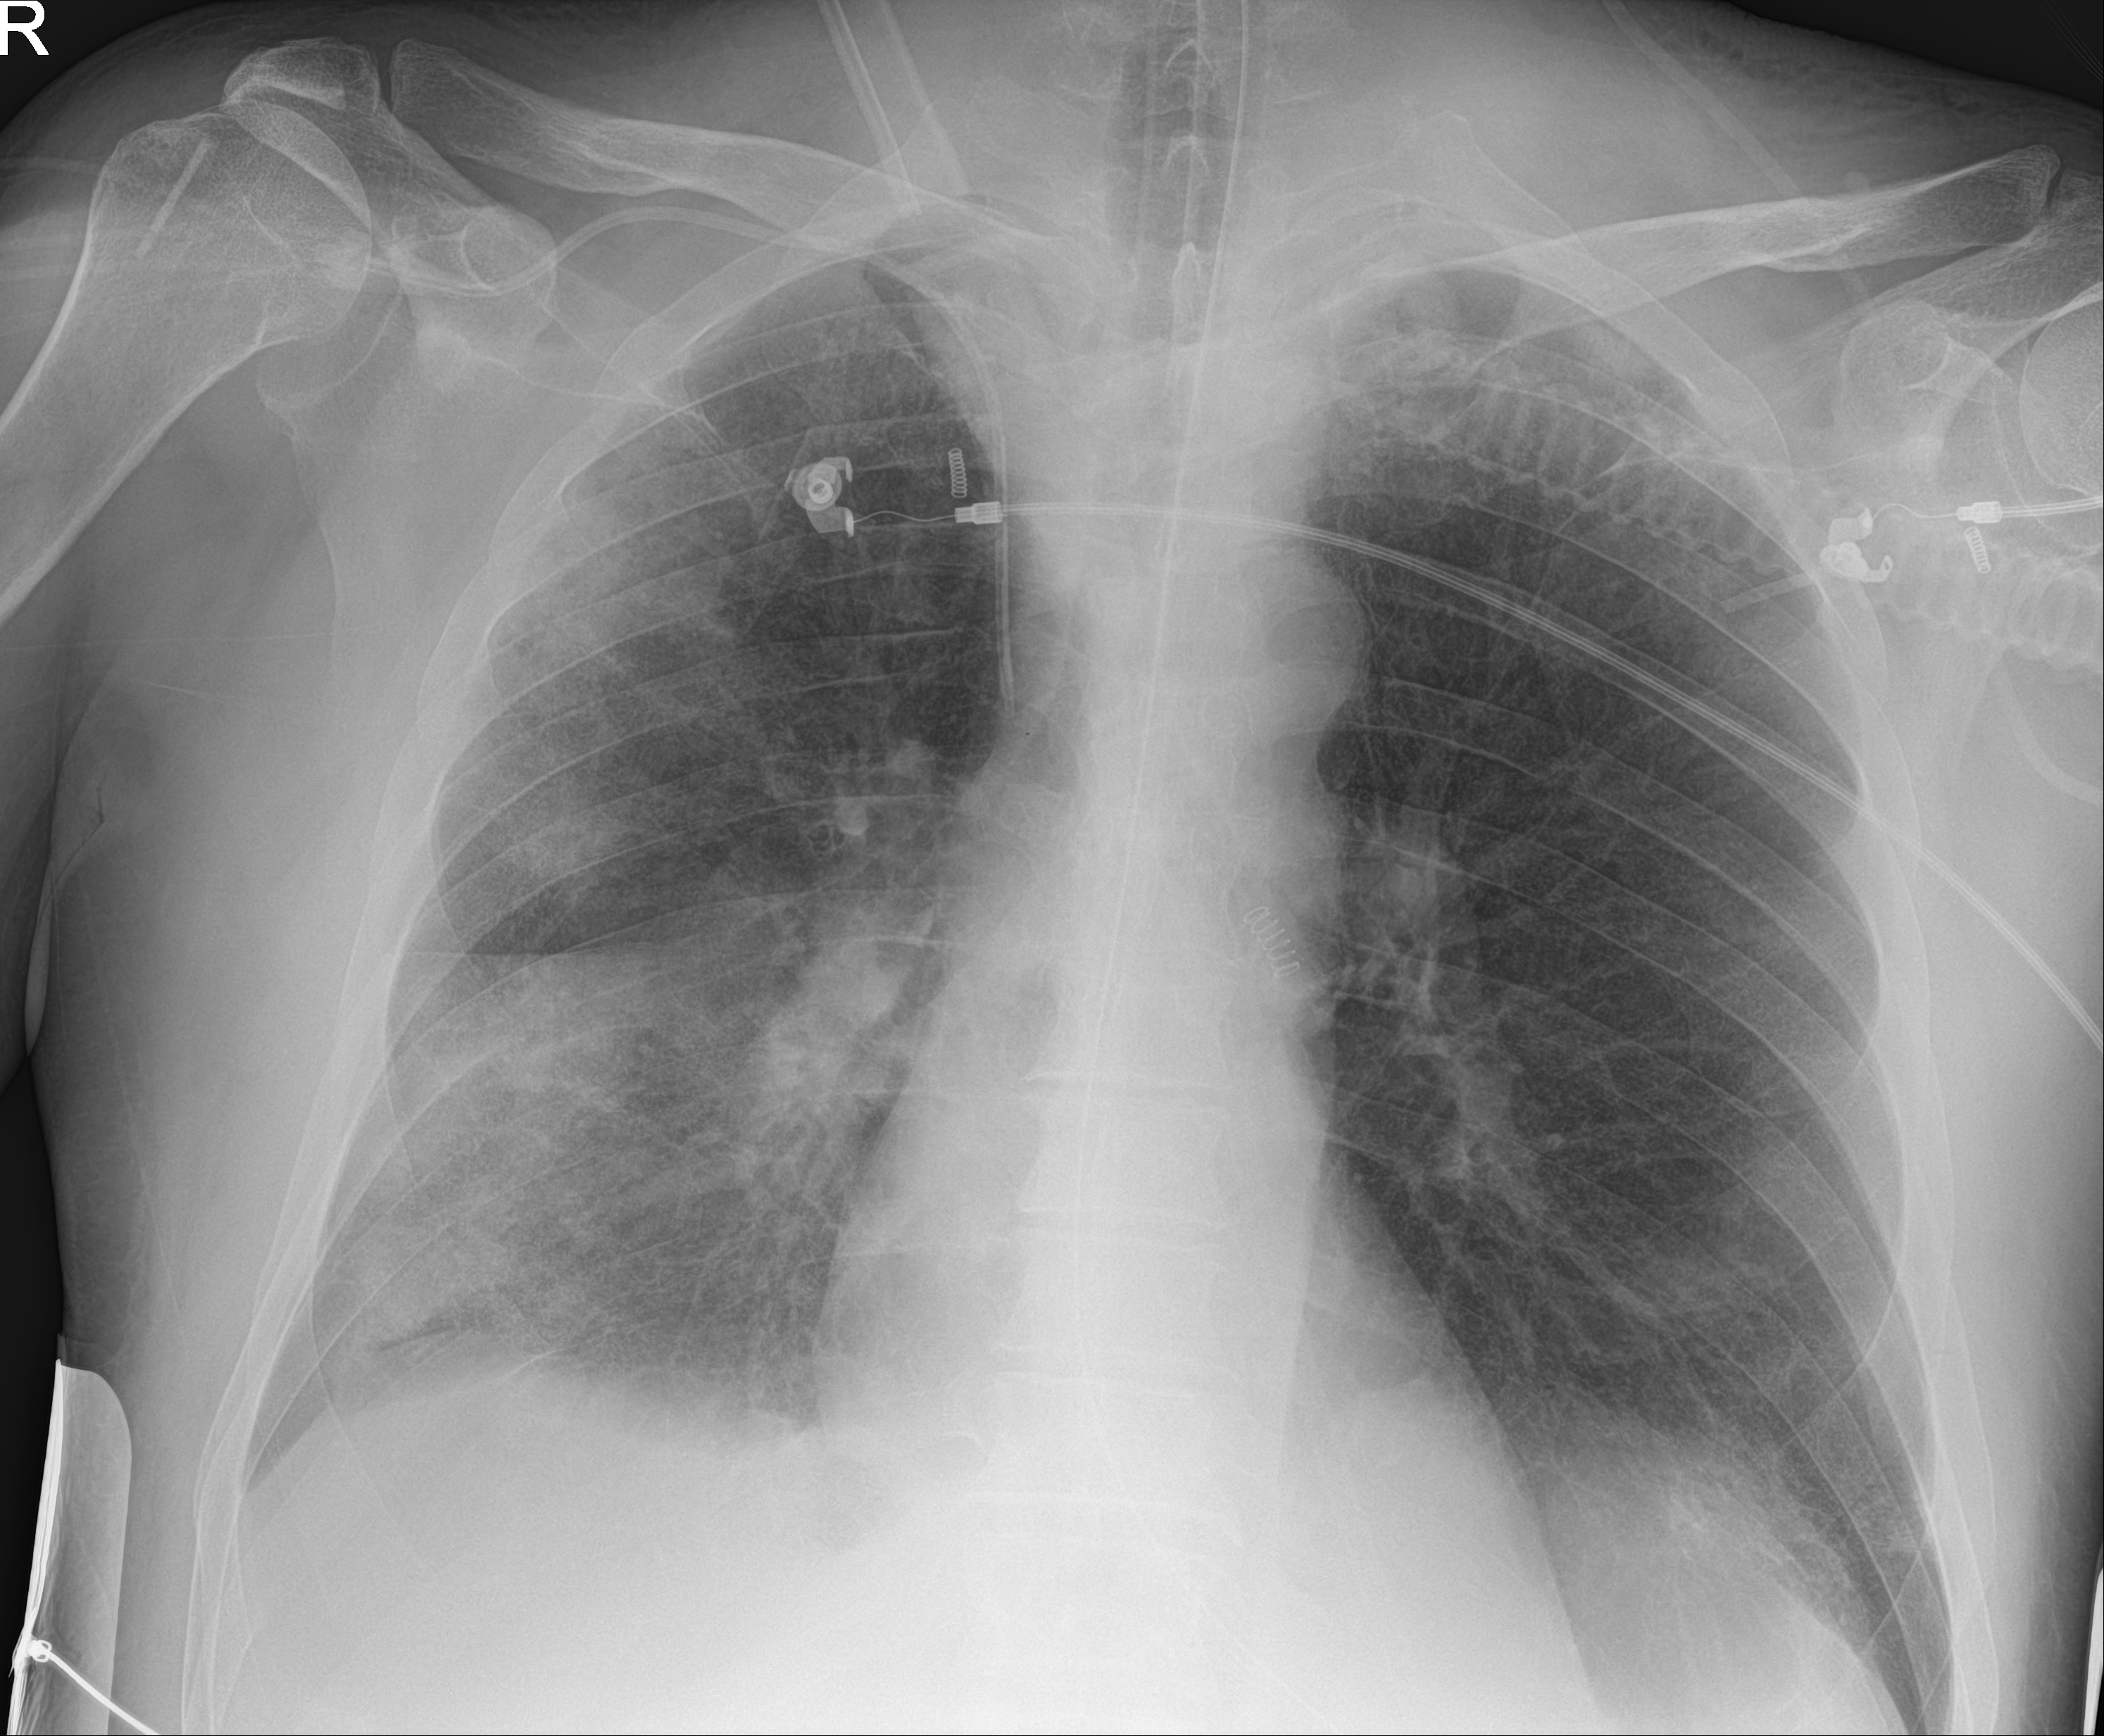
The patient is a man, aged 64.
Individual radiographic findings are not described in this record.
Chest radiograph, anteroposterior (AP) view.
A nasopharyngeal swab confirmed SARS-CoV-2 infection in this patient.